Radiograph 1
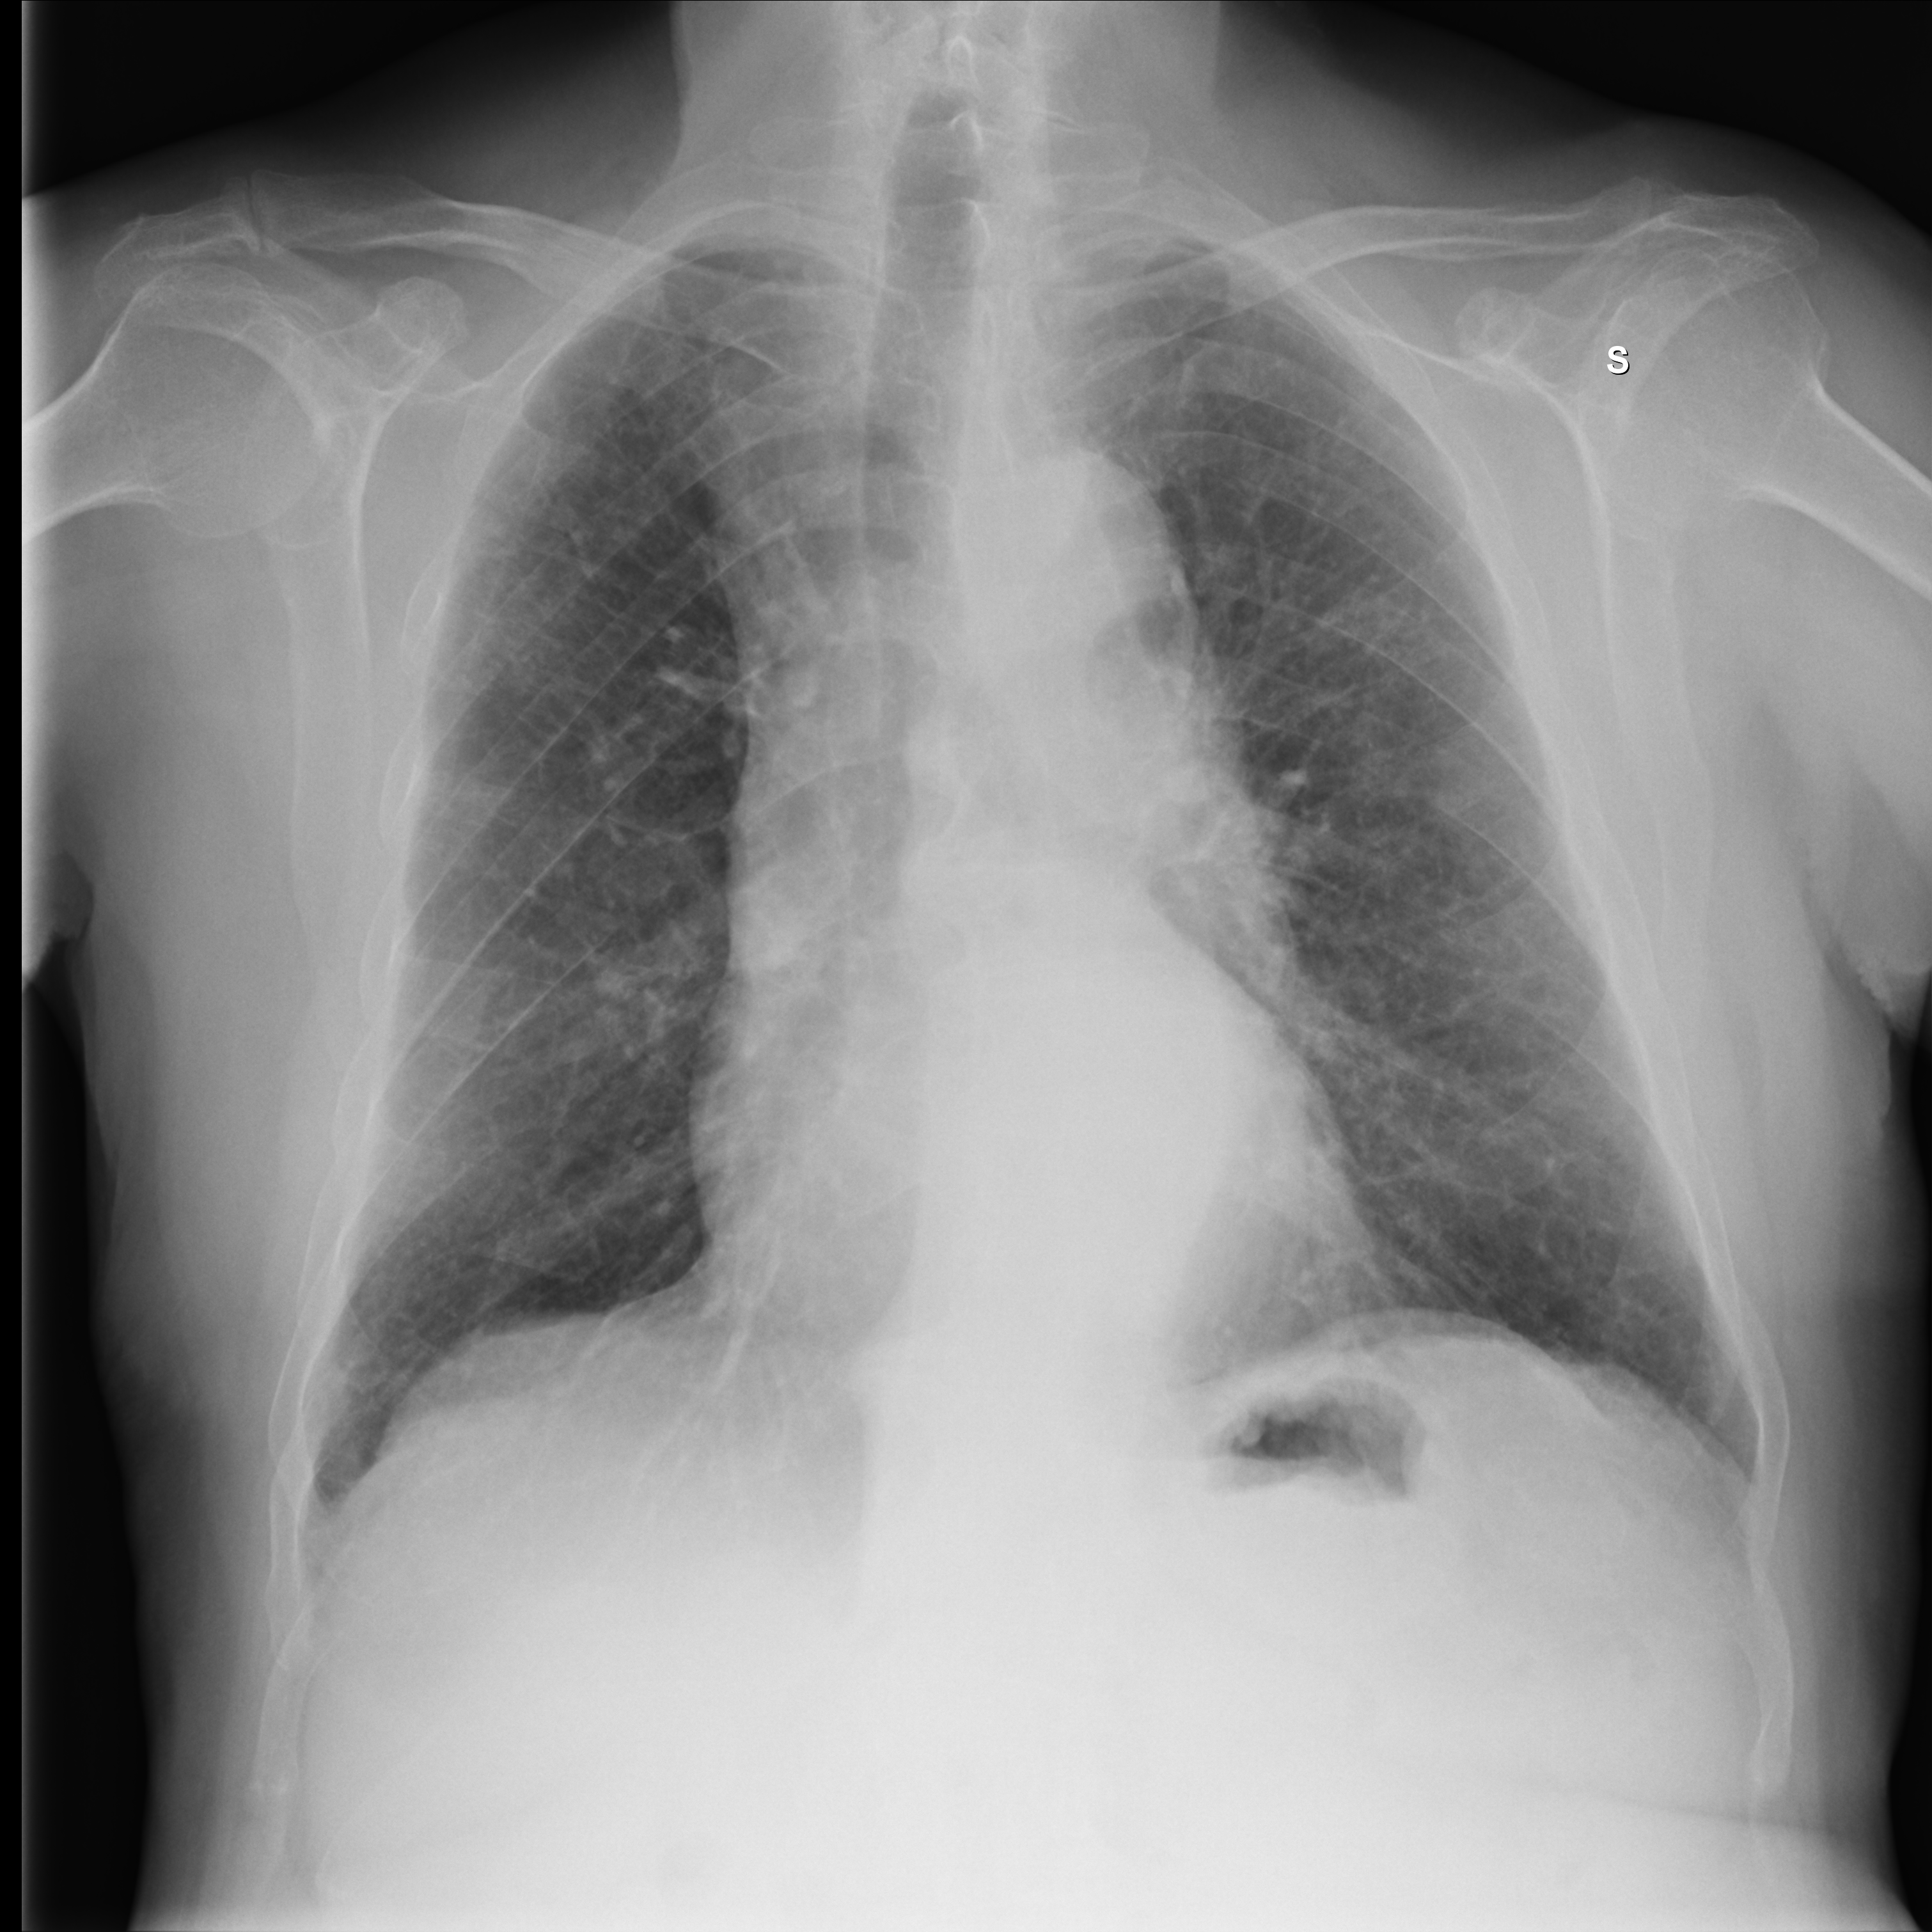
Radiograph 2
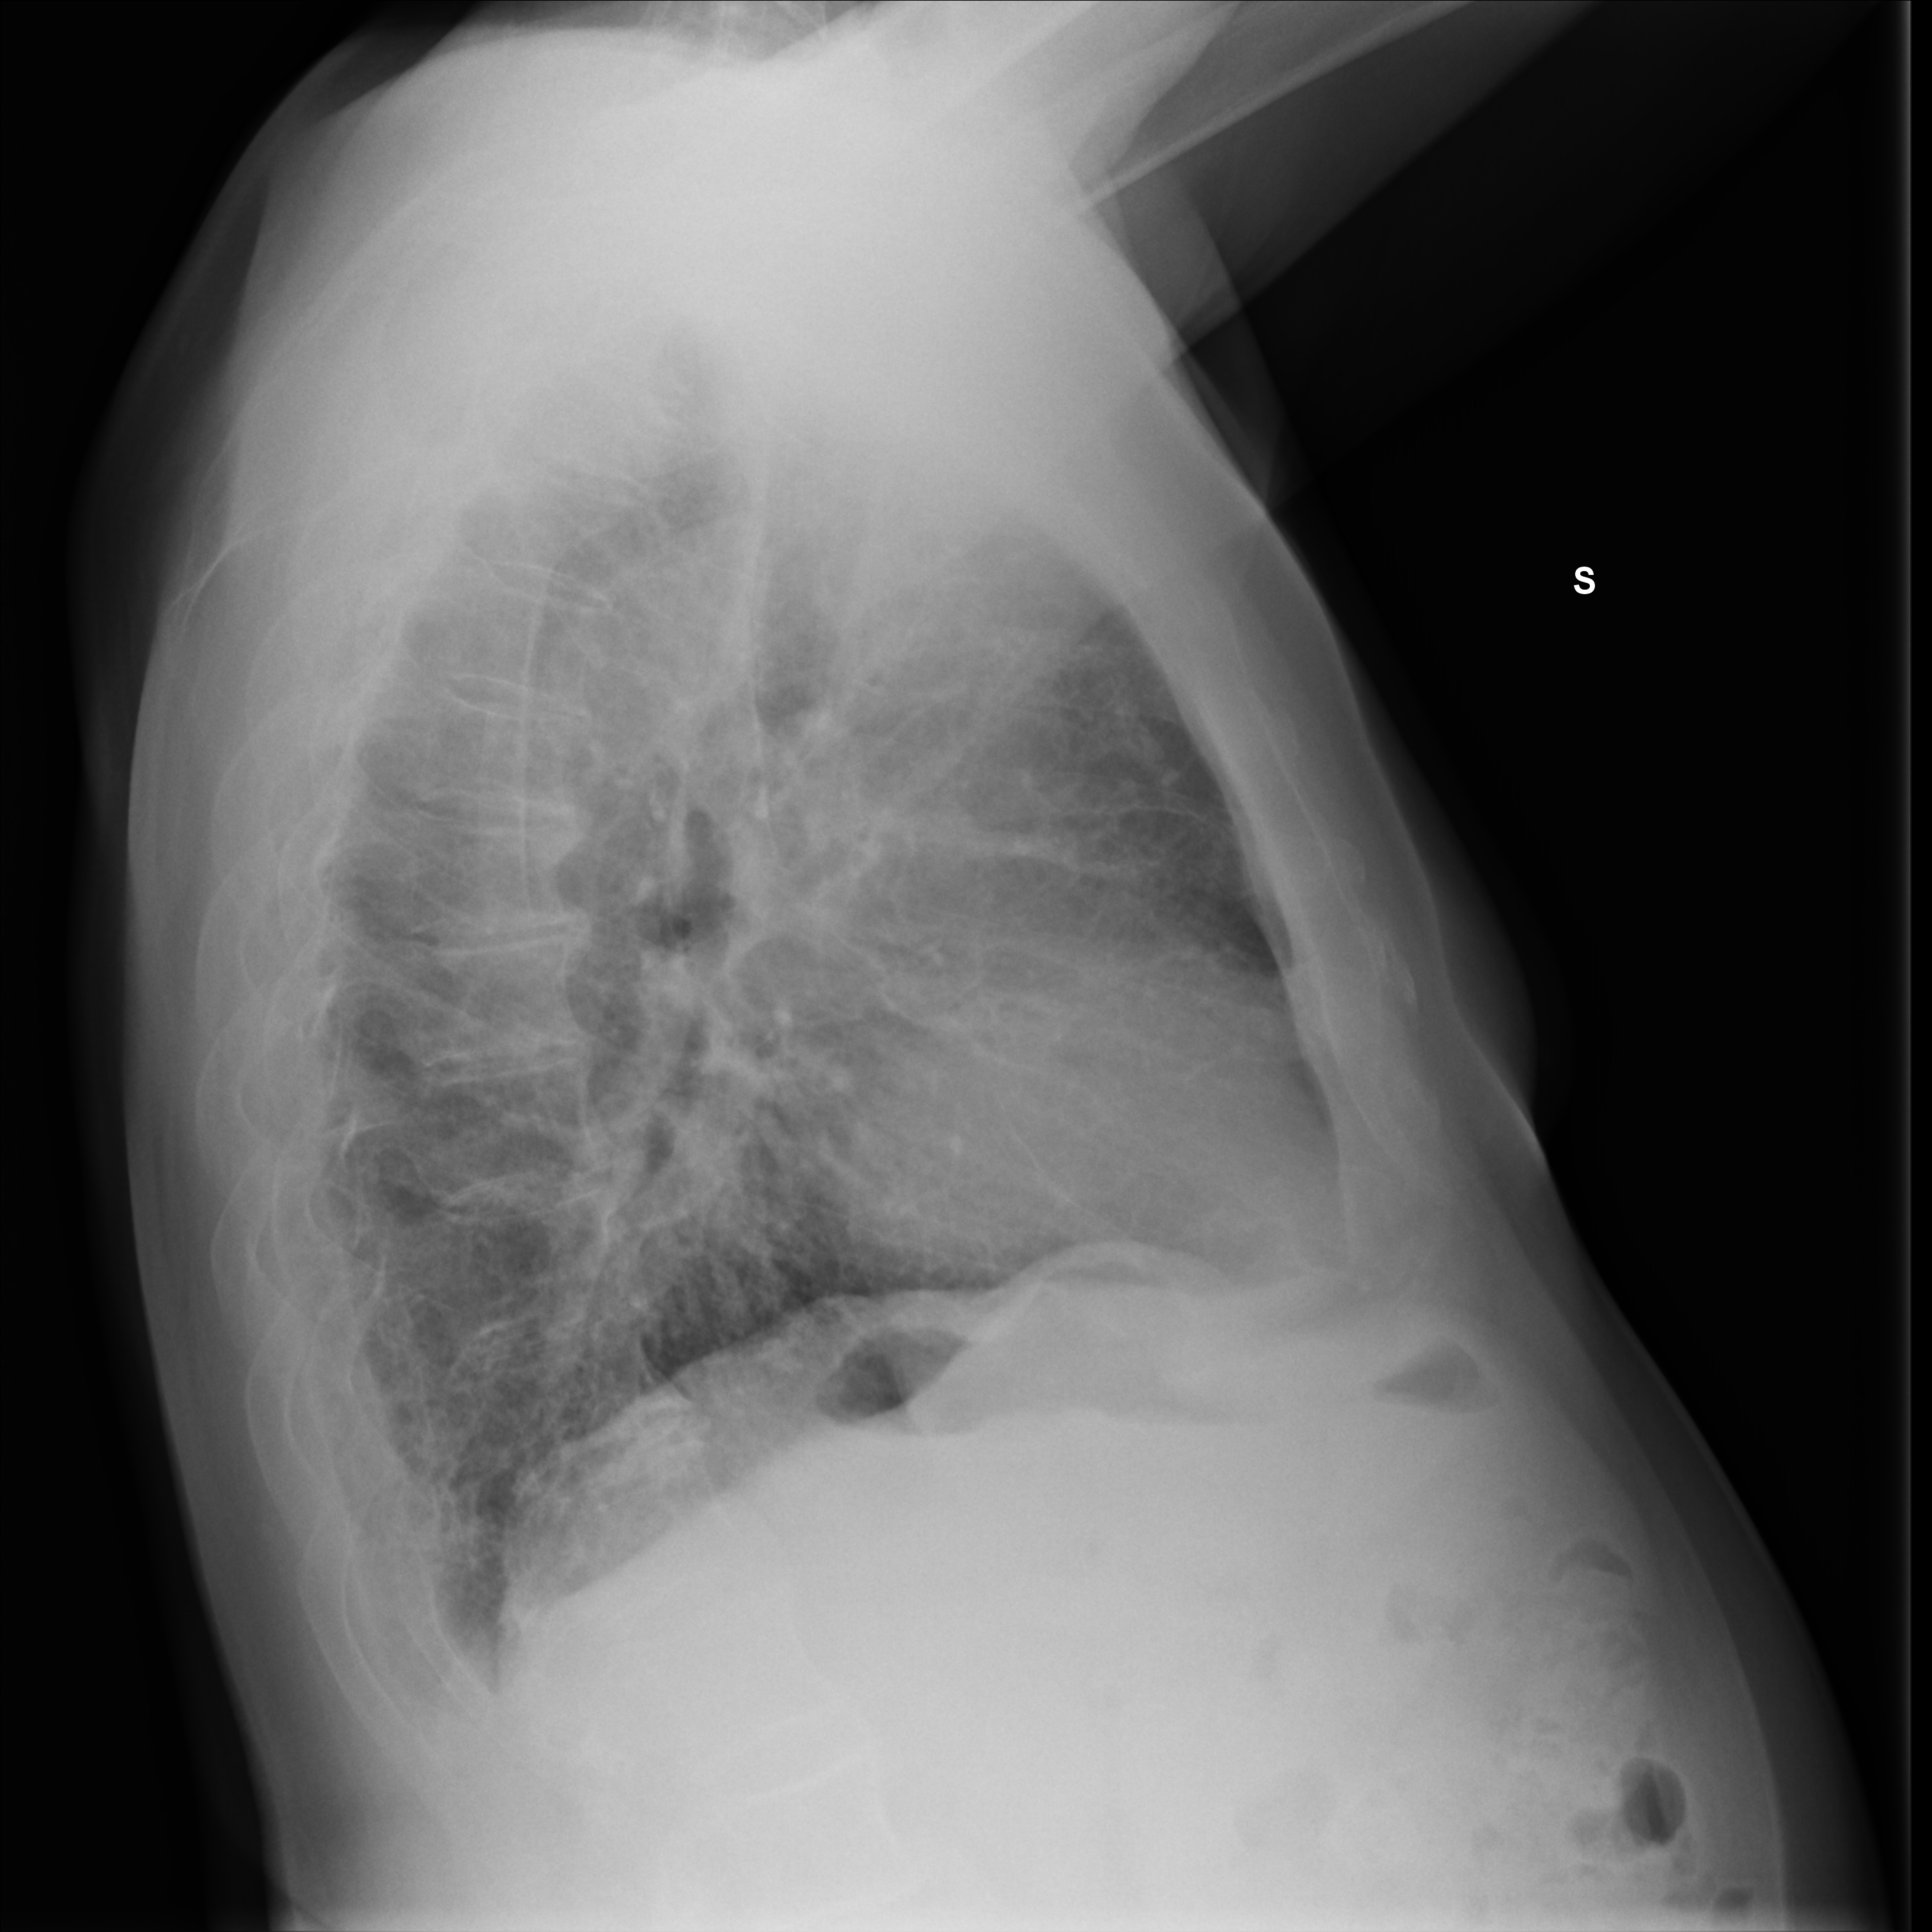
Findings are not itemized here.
Two chest films of the same patient: PA (Radiograph 1), lateral (Radiograph 2).
LABORATORY (SARS-CoV-2, nasopharyngeal swab):
Negative.
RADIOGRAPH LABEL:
No apparent lung abnormality.